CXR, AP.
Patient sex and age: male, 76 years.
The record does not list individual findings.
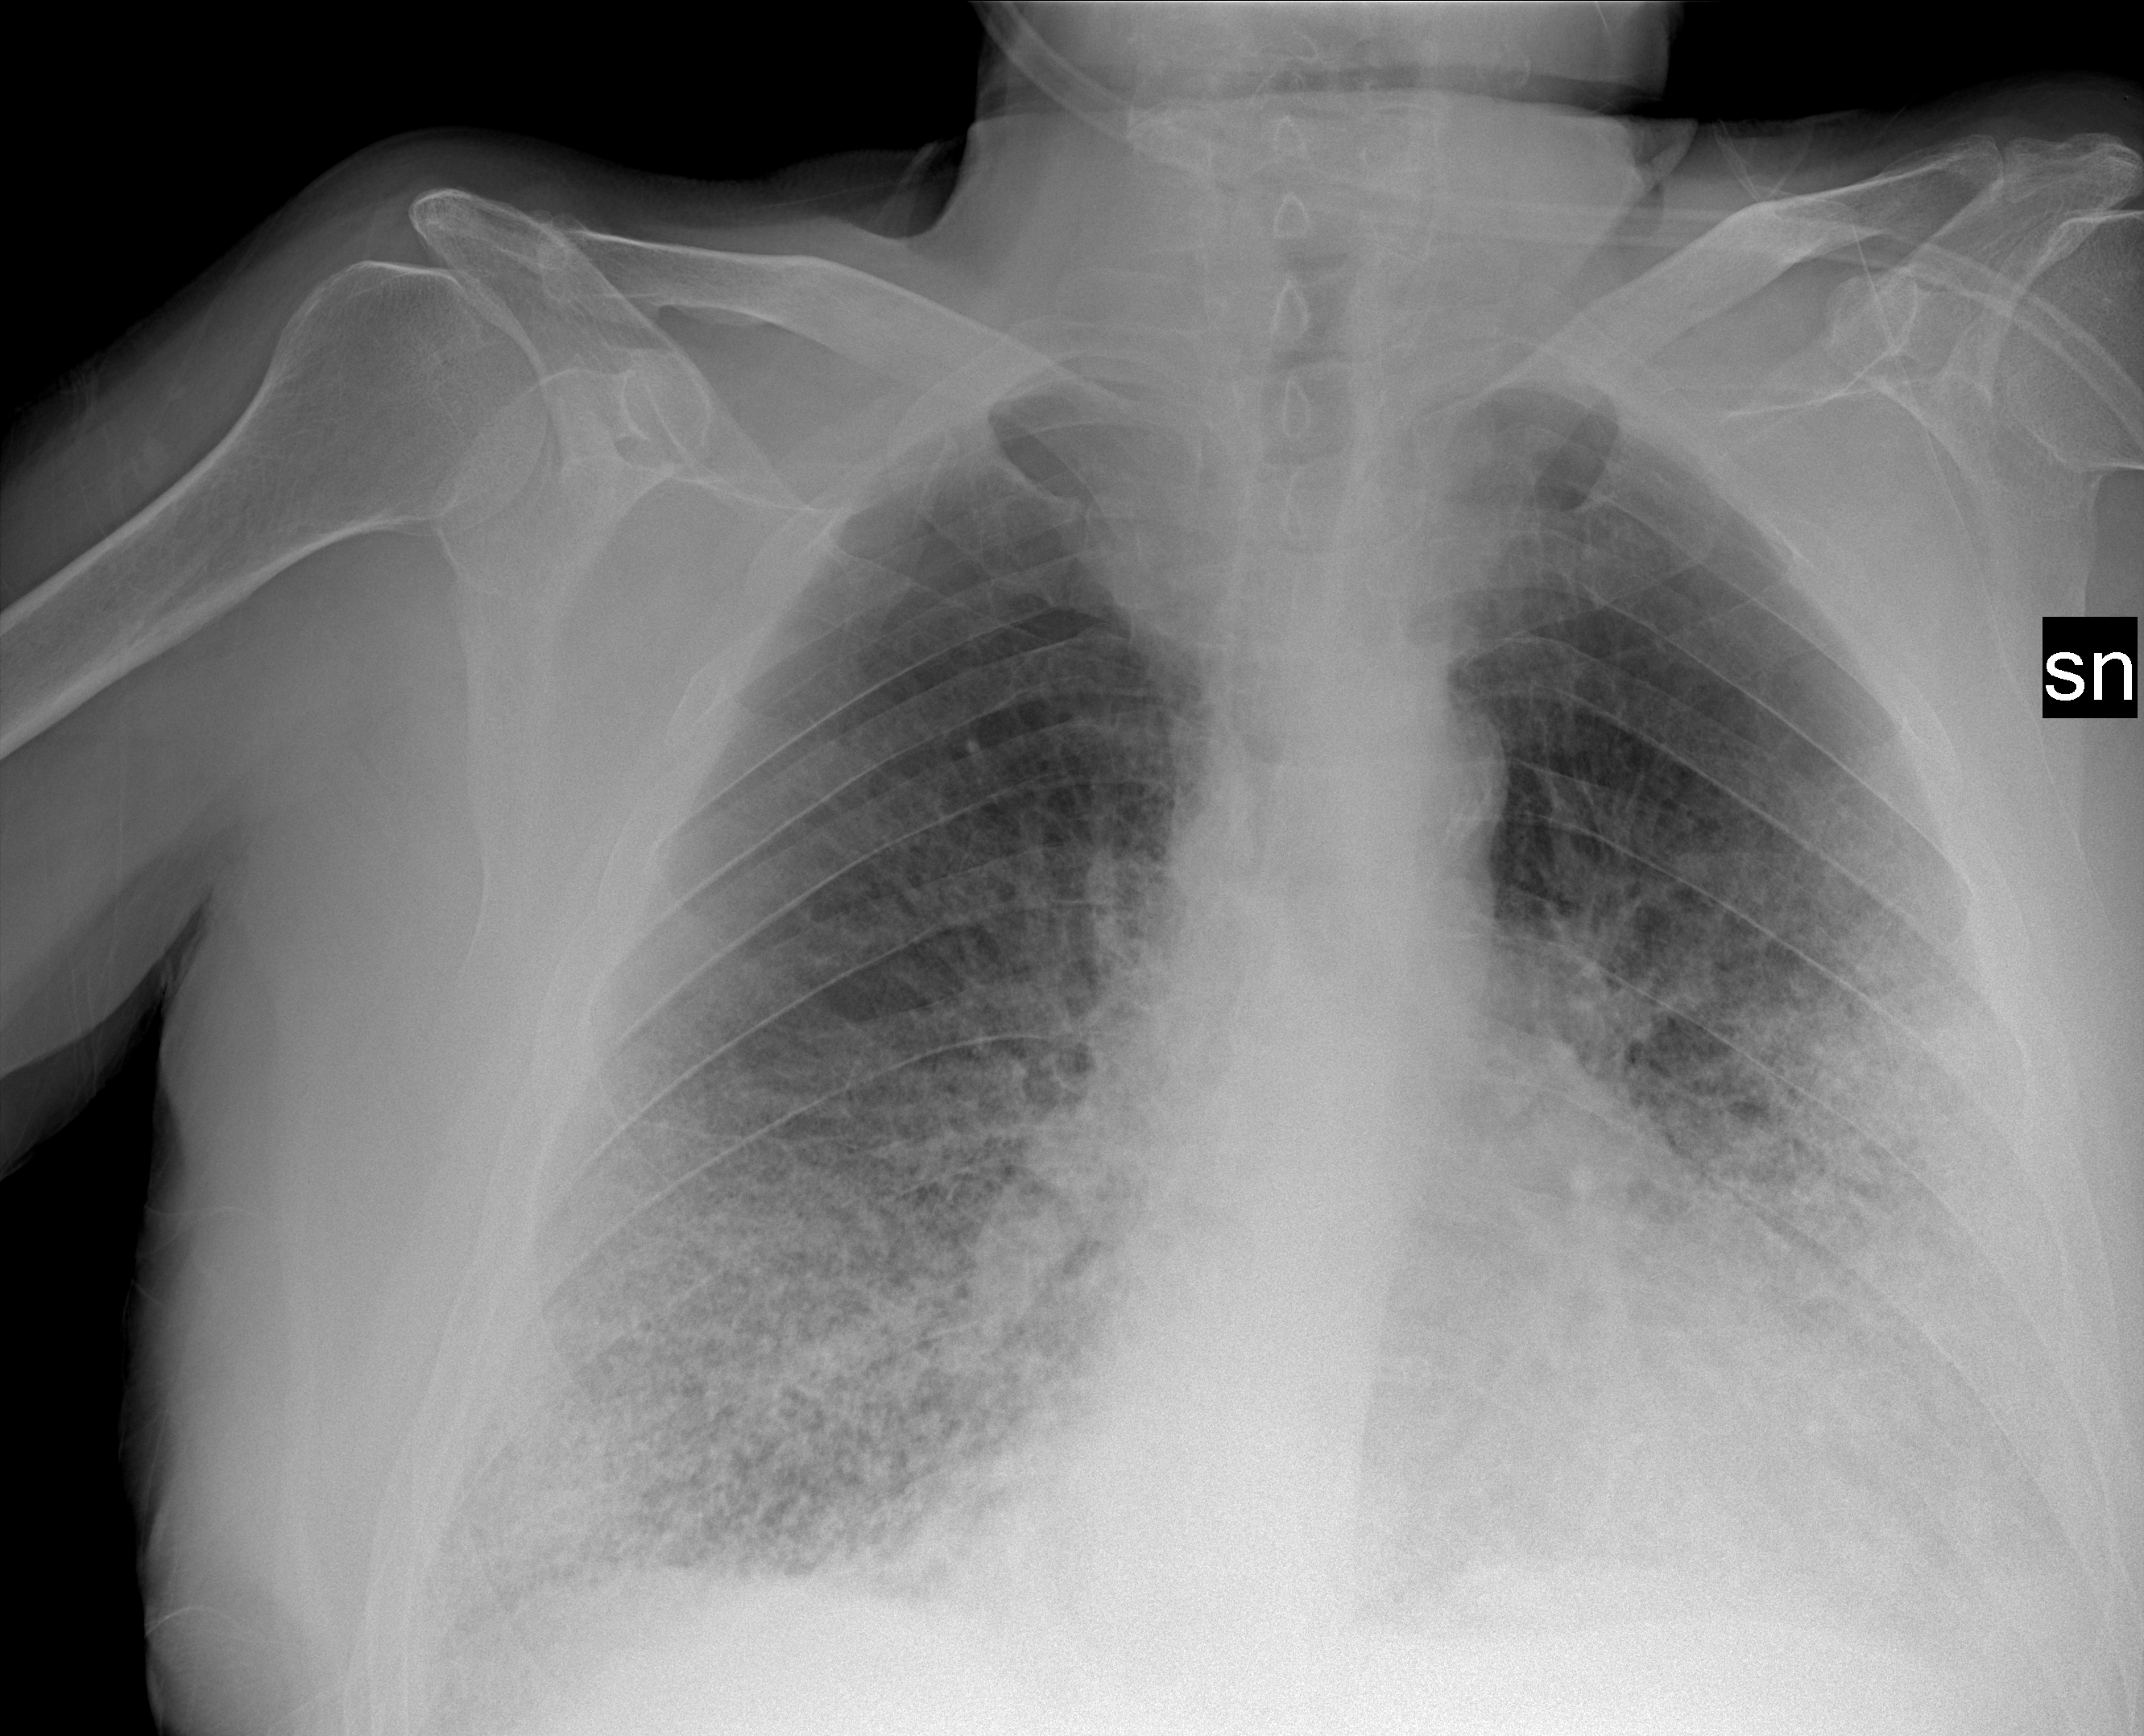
Radiologists recorded an abnormal finding.
Laboratory testing of a nasopharyngeal swab was positive for SARS-CoV-2.